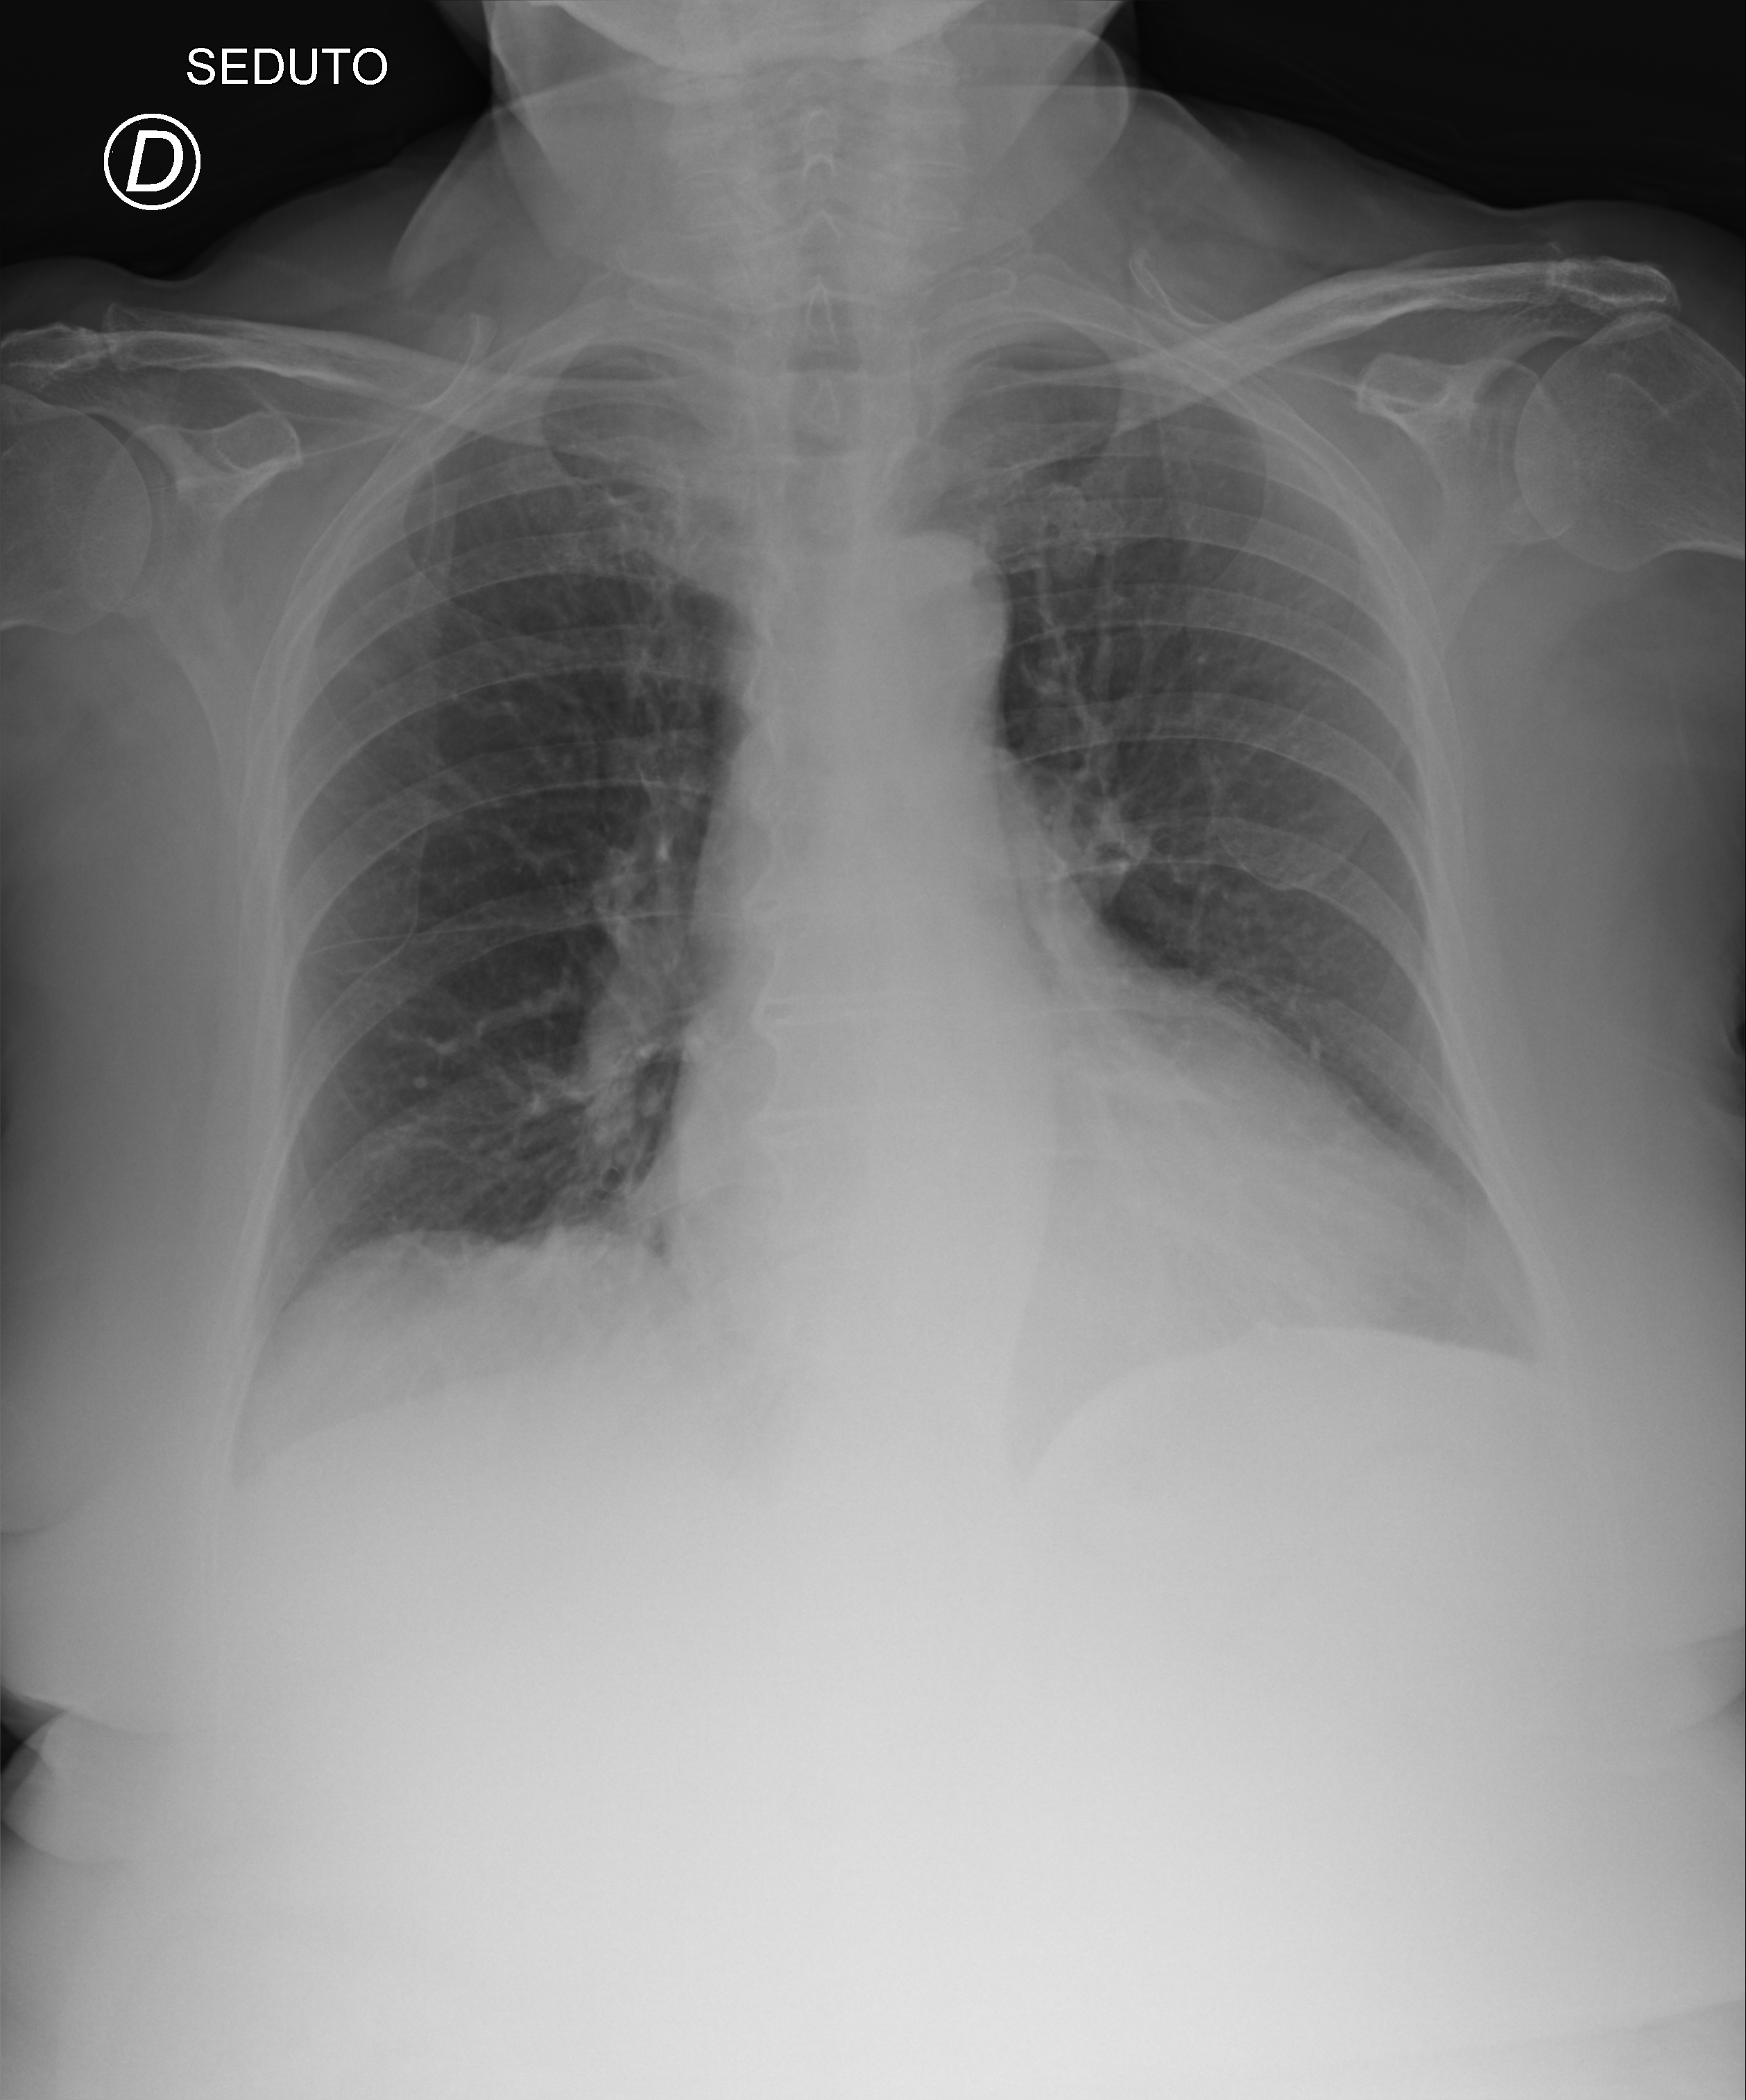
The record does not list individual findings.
Chest X-ray, AP (anteroposterior) projection.
A nasopharyngeal swab did not detect SARS-CoV-2 in this patient.
No apparent lung abnormality was recorded.